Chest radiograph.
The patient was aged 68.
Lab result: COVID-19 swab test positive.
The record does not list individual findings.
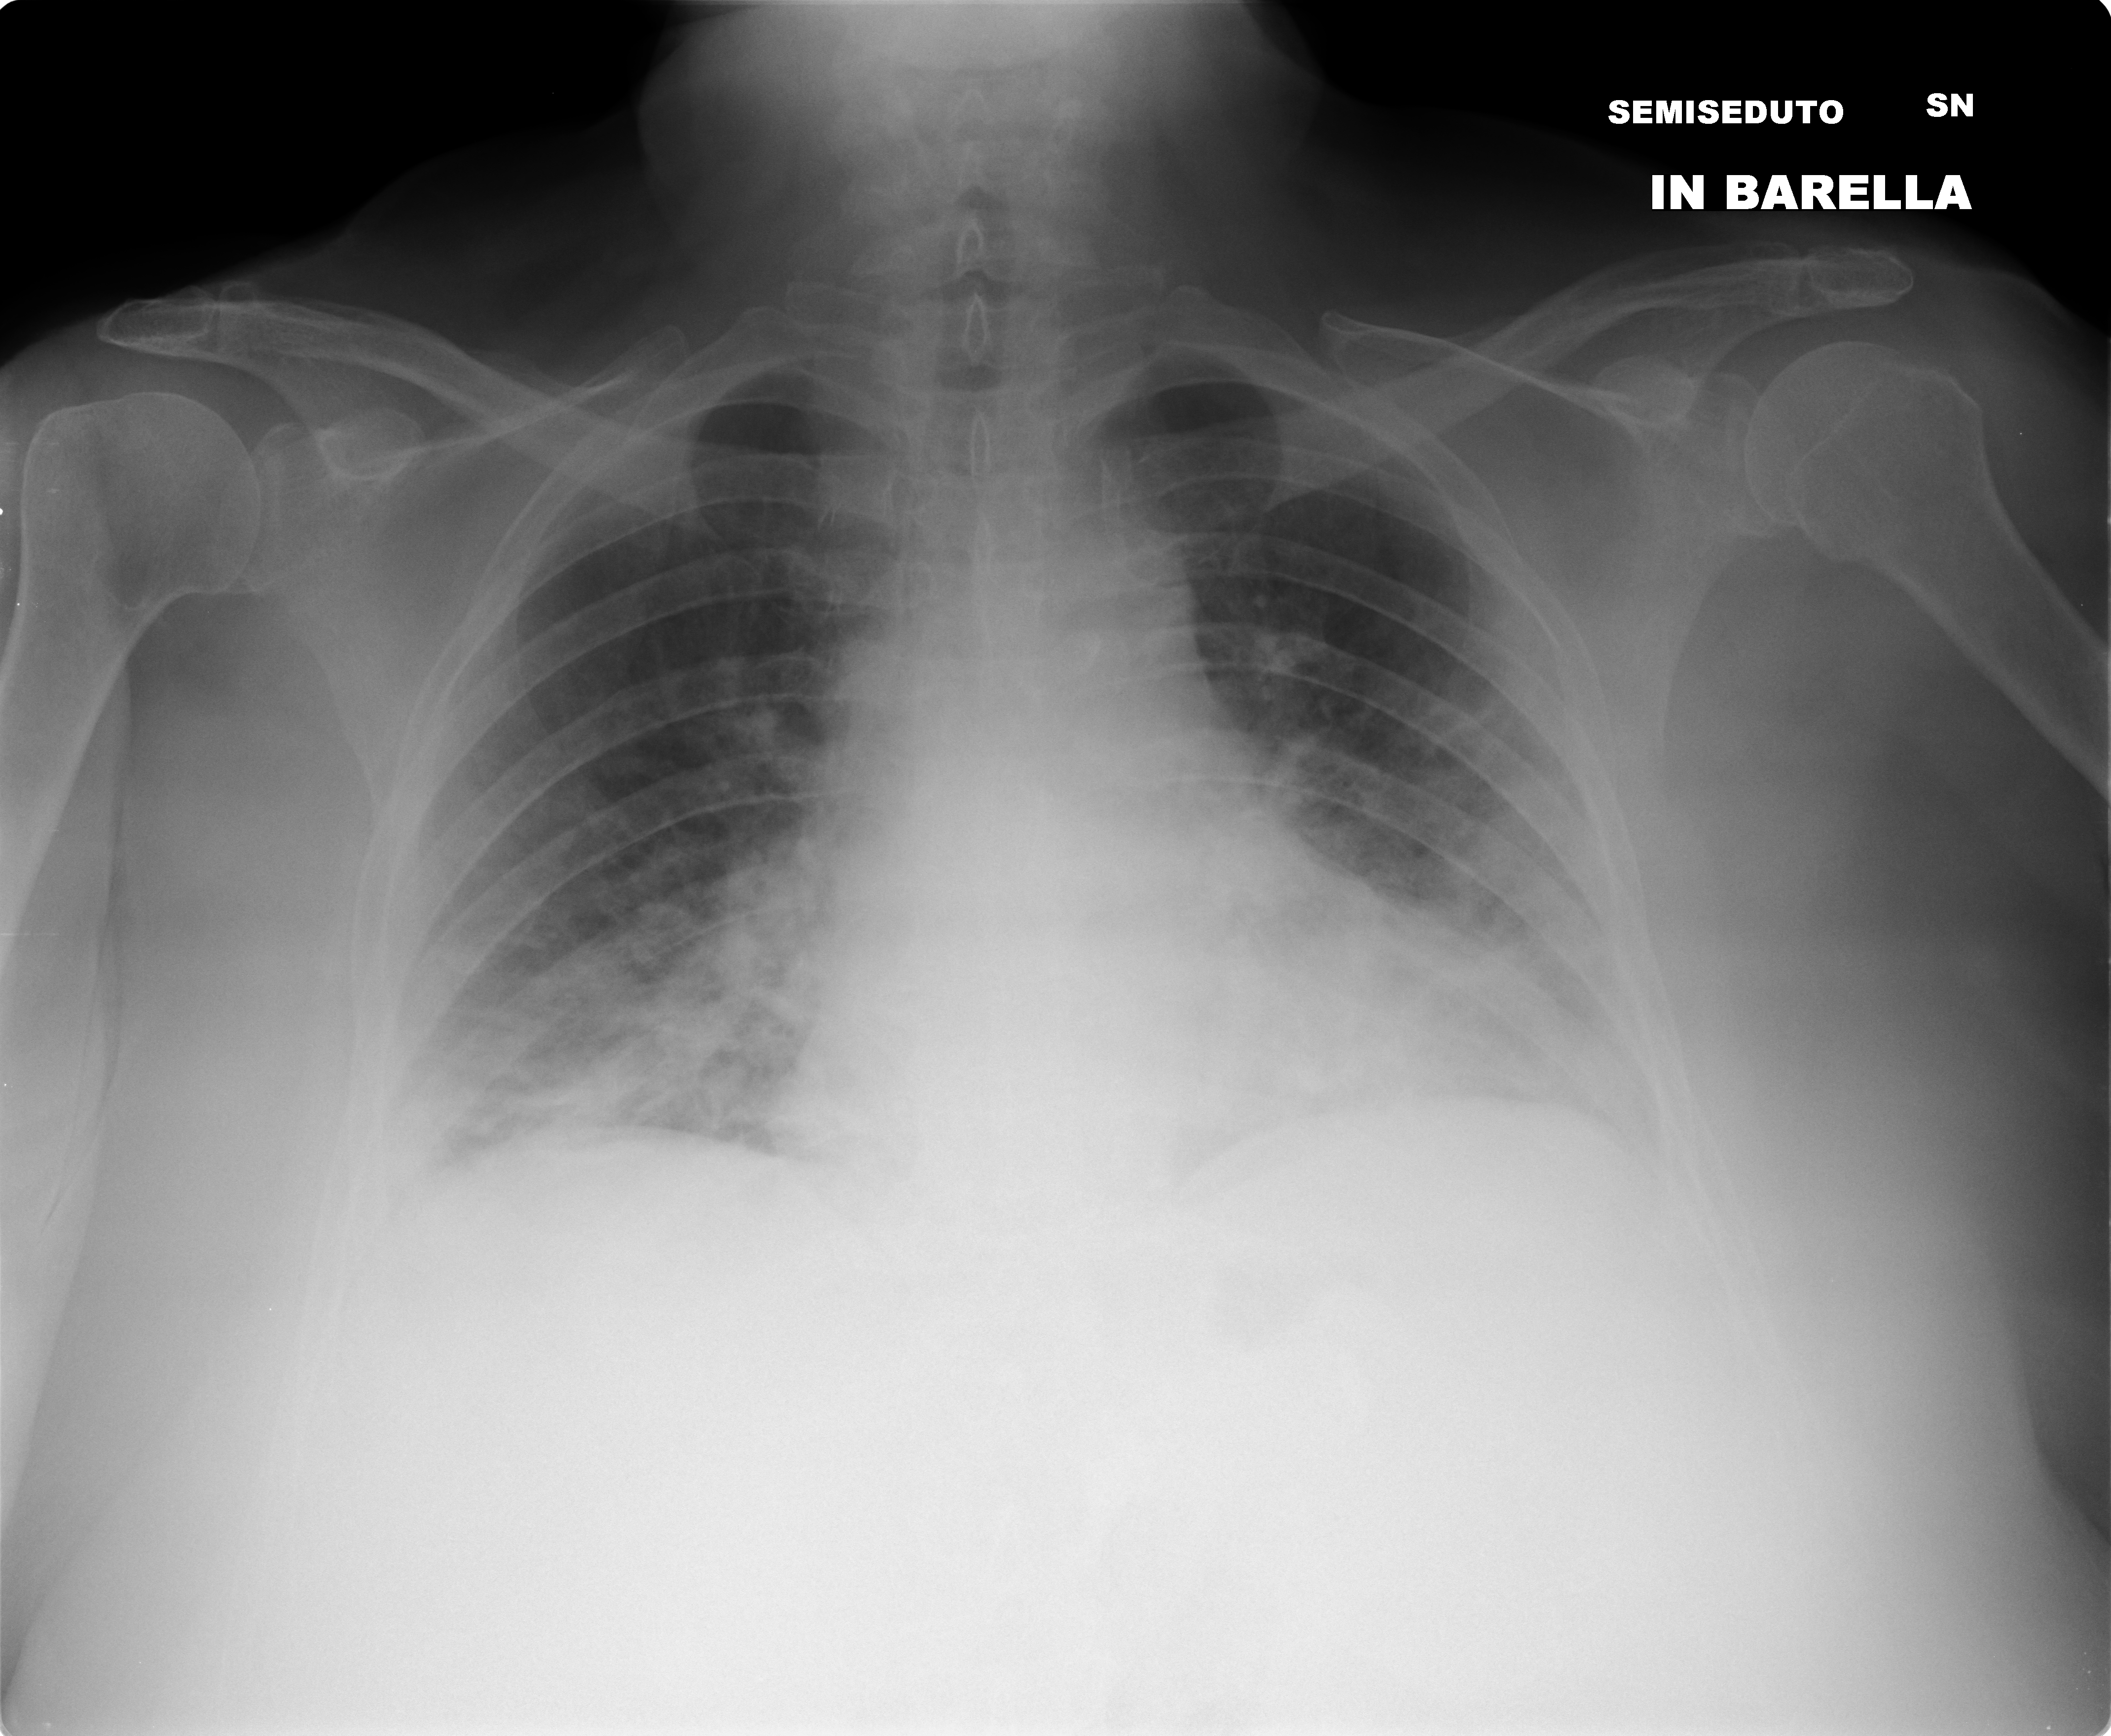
Patient sex: female
Radiologists' label: radiological finding recorded